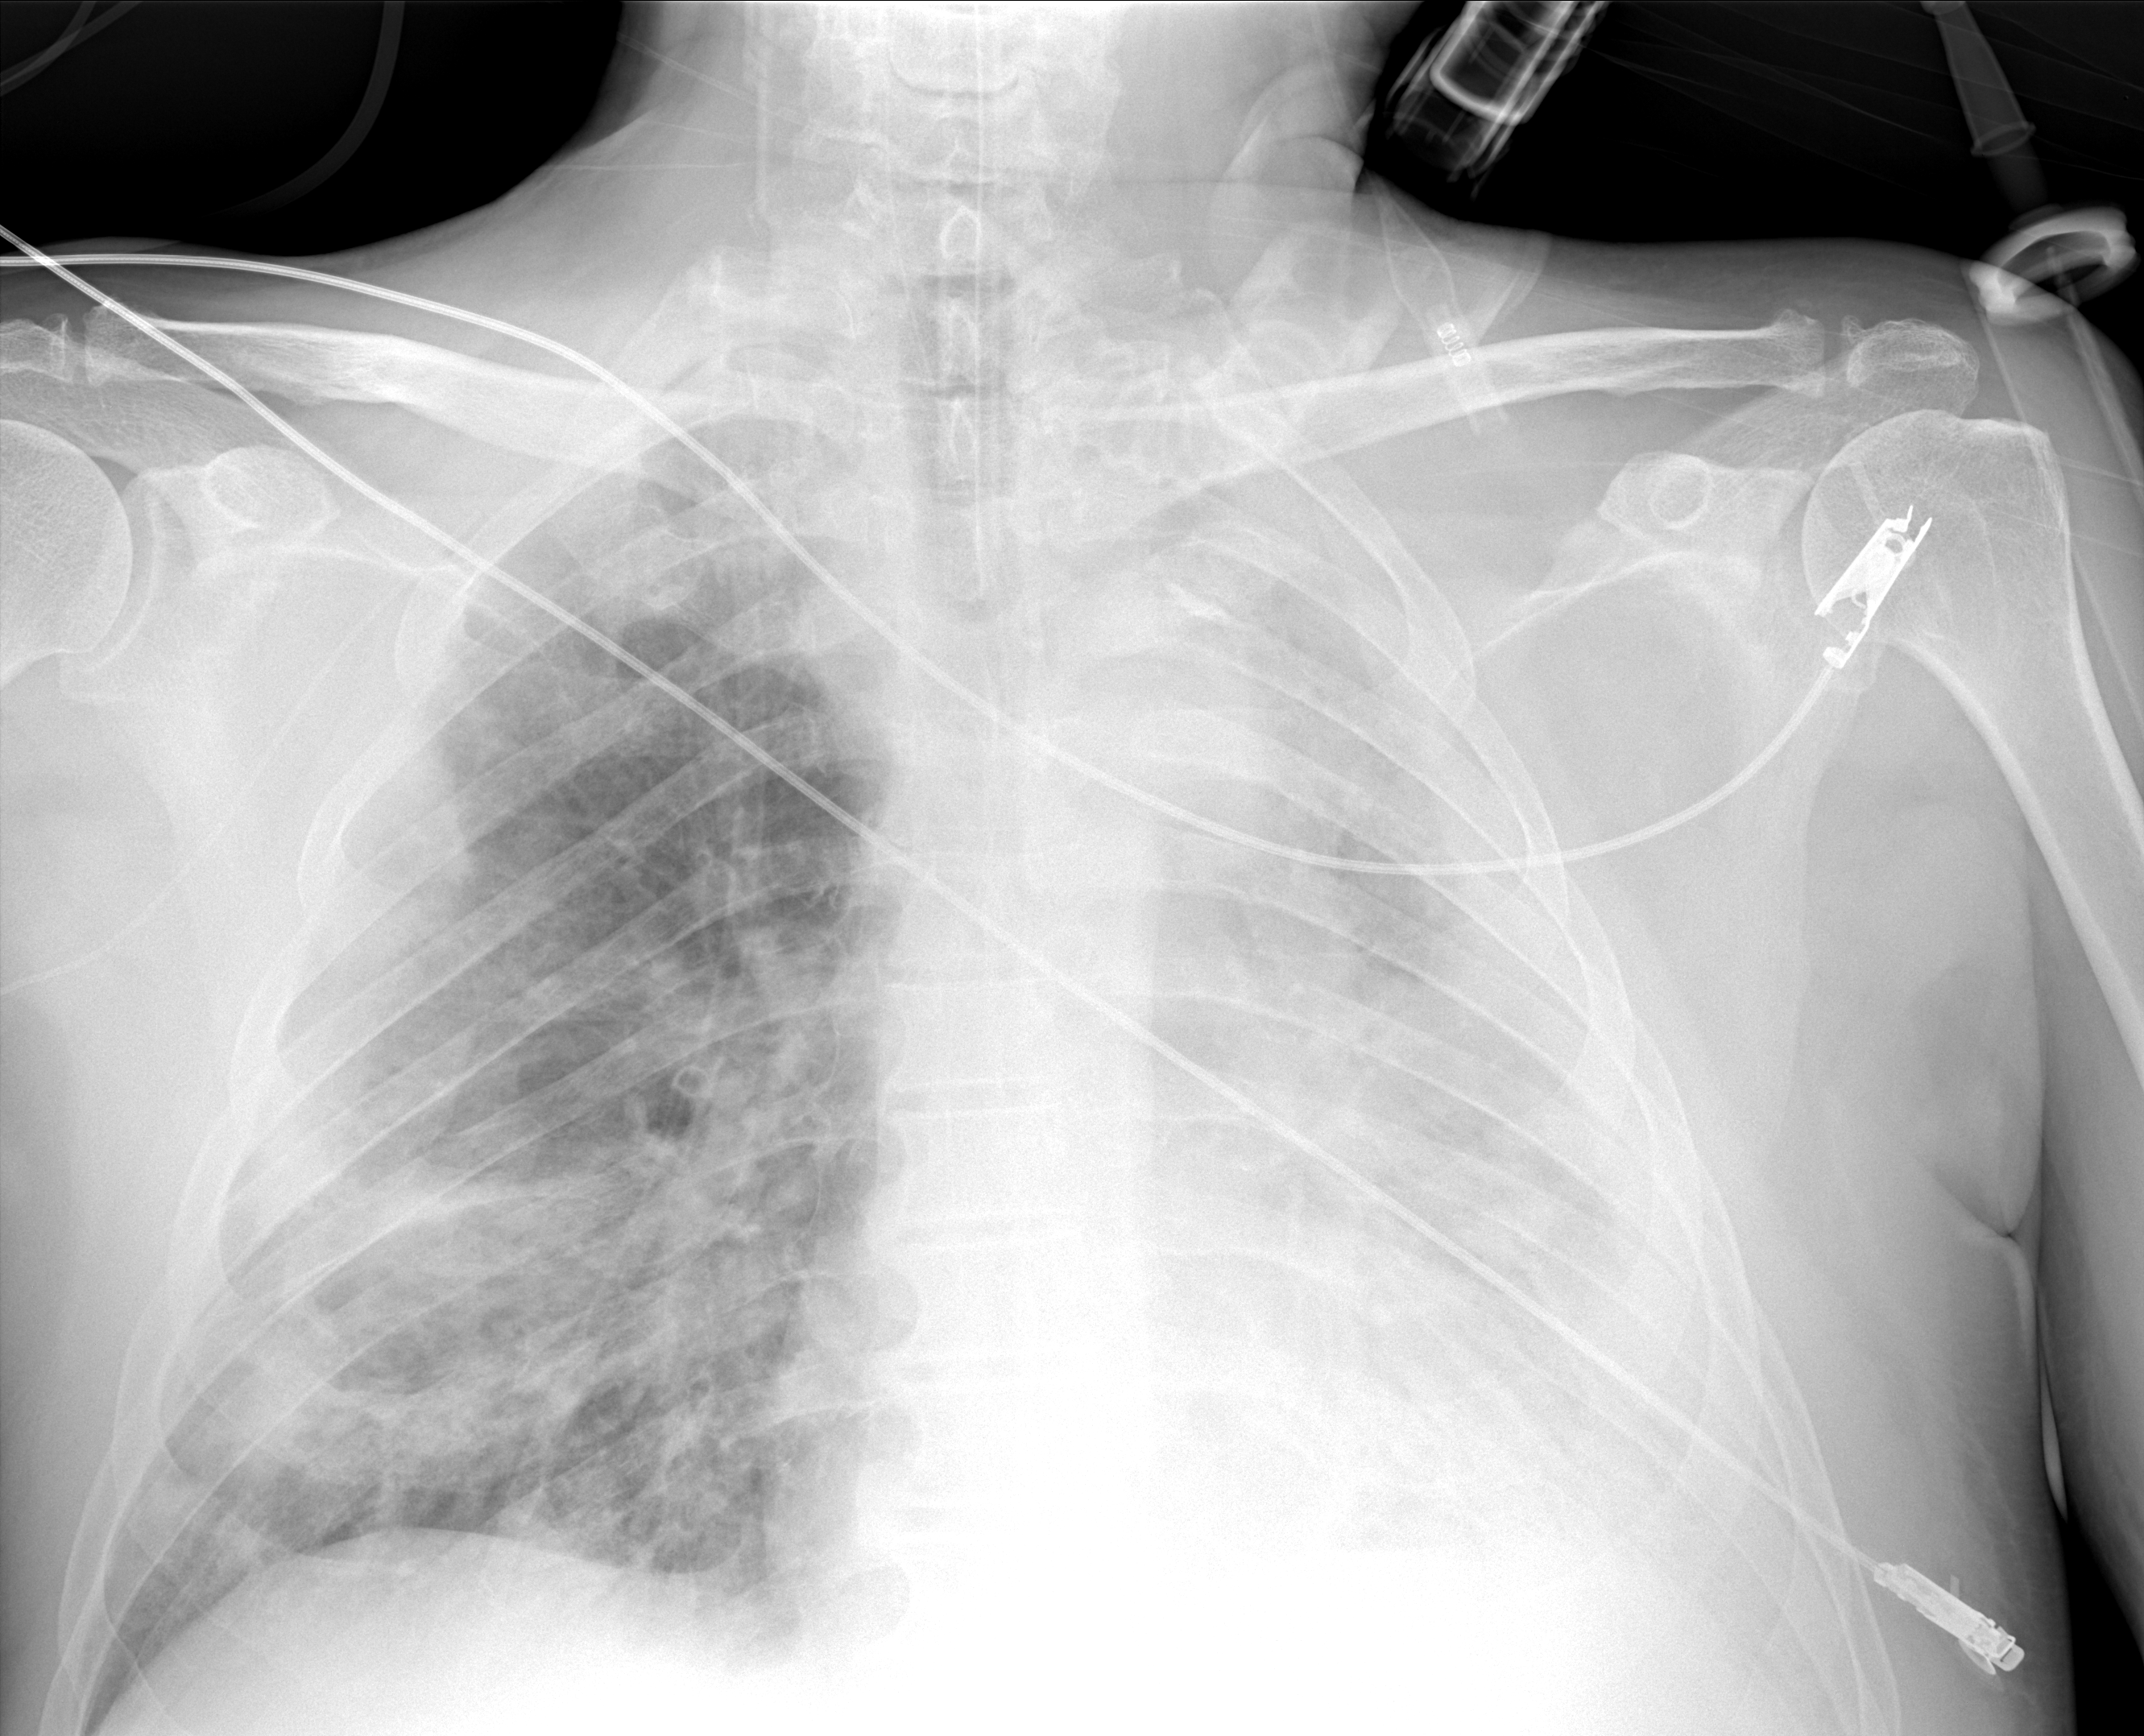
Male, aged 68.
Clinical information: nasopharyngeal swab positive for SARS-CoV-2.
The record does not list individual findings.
This is a chest radiograph in the AP (anteroposterior) projection.
The examination was labelled abnormal by radiologists.